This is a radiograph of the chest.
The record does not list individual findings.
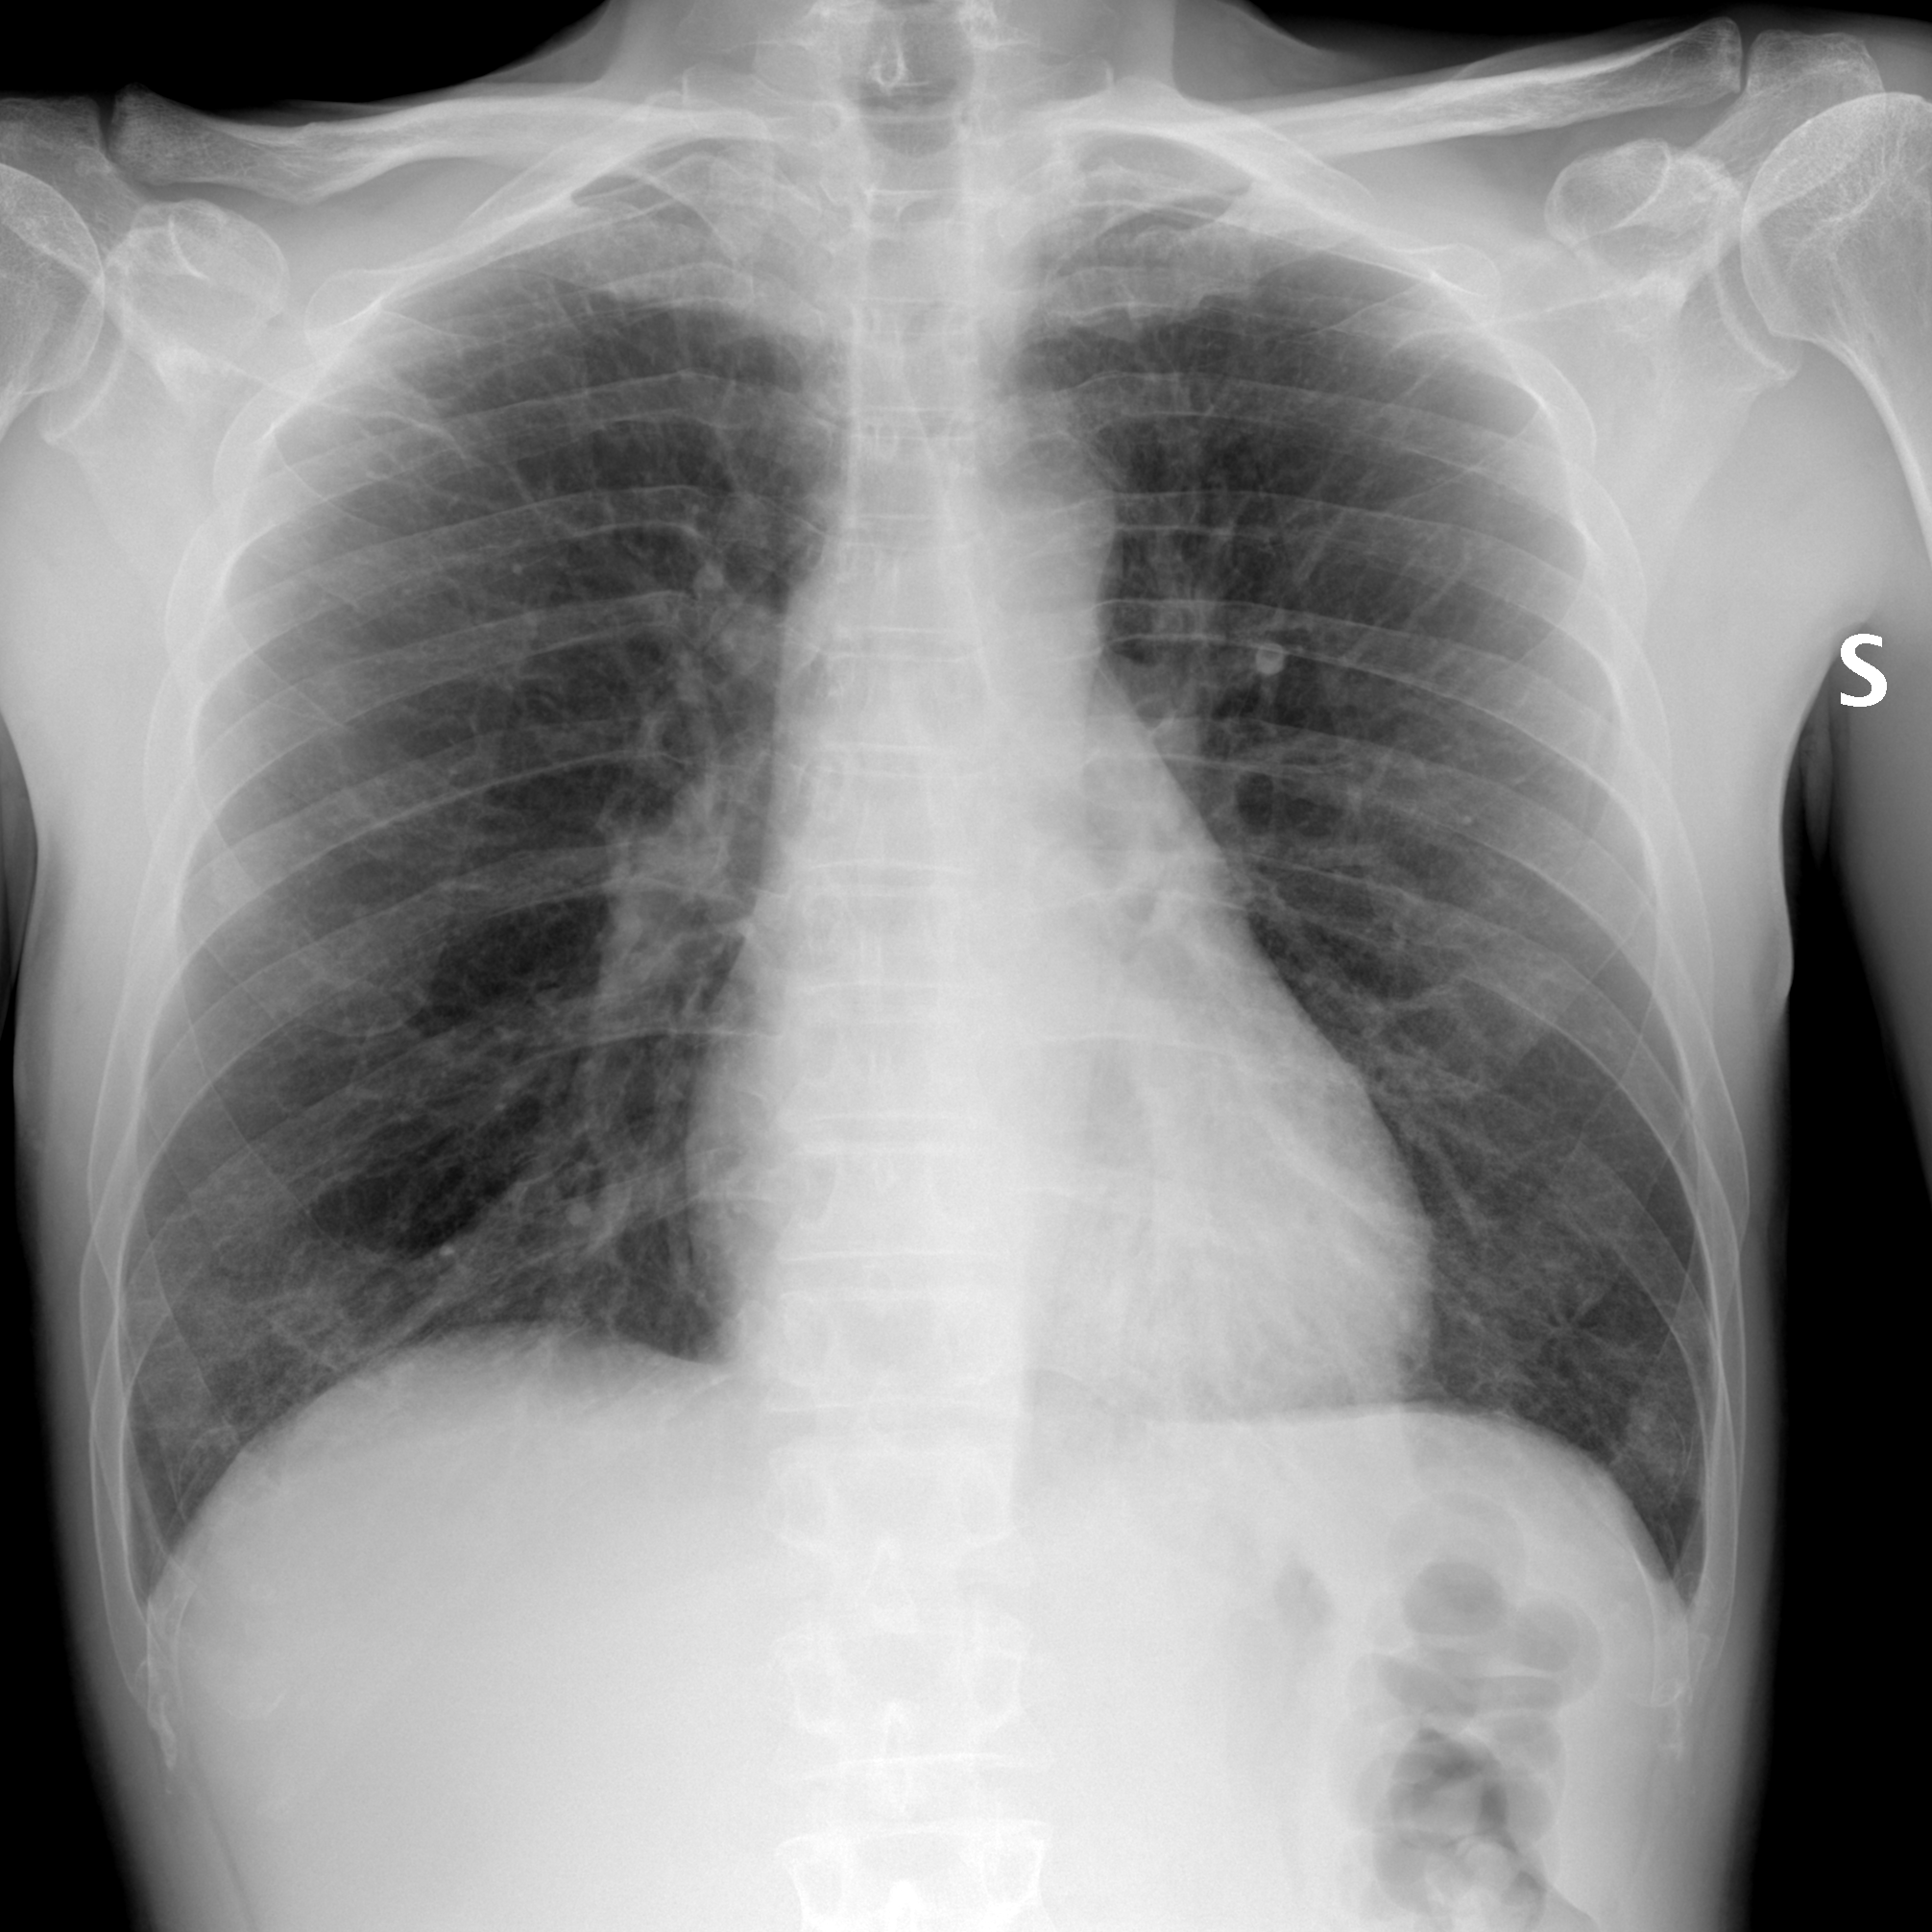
COVID-19 swab result:
Positive (virus detected).